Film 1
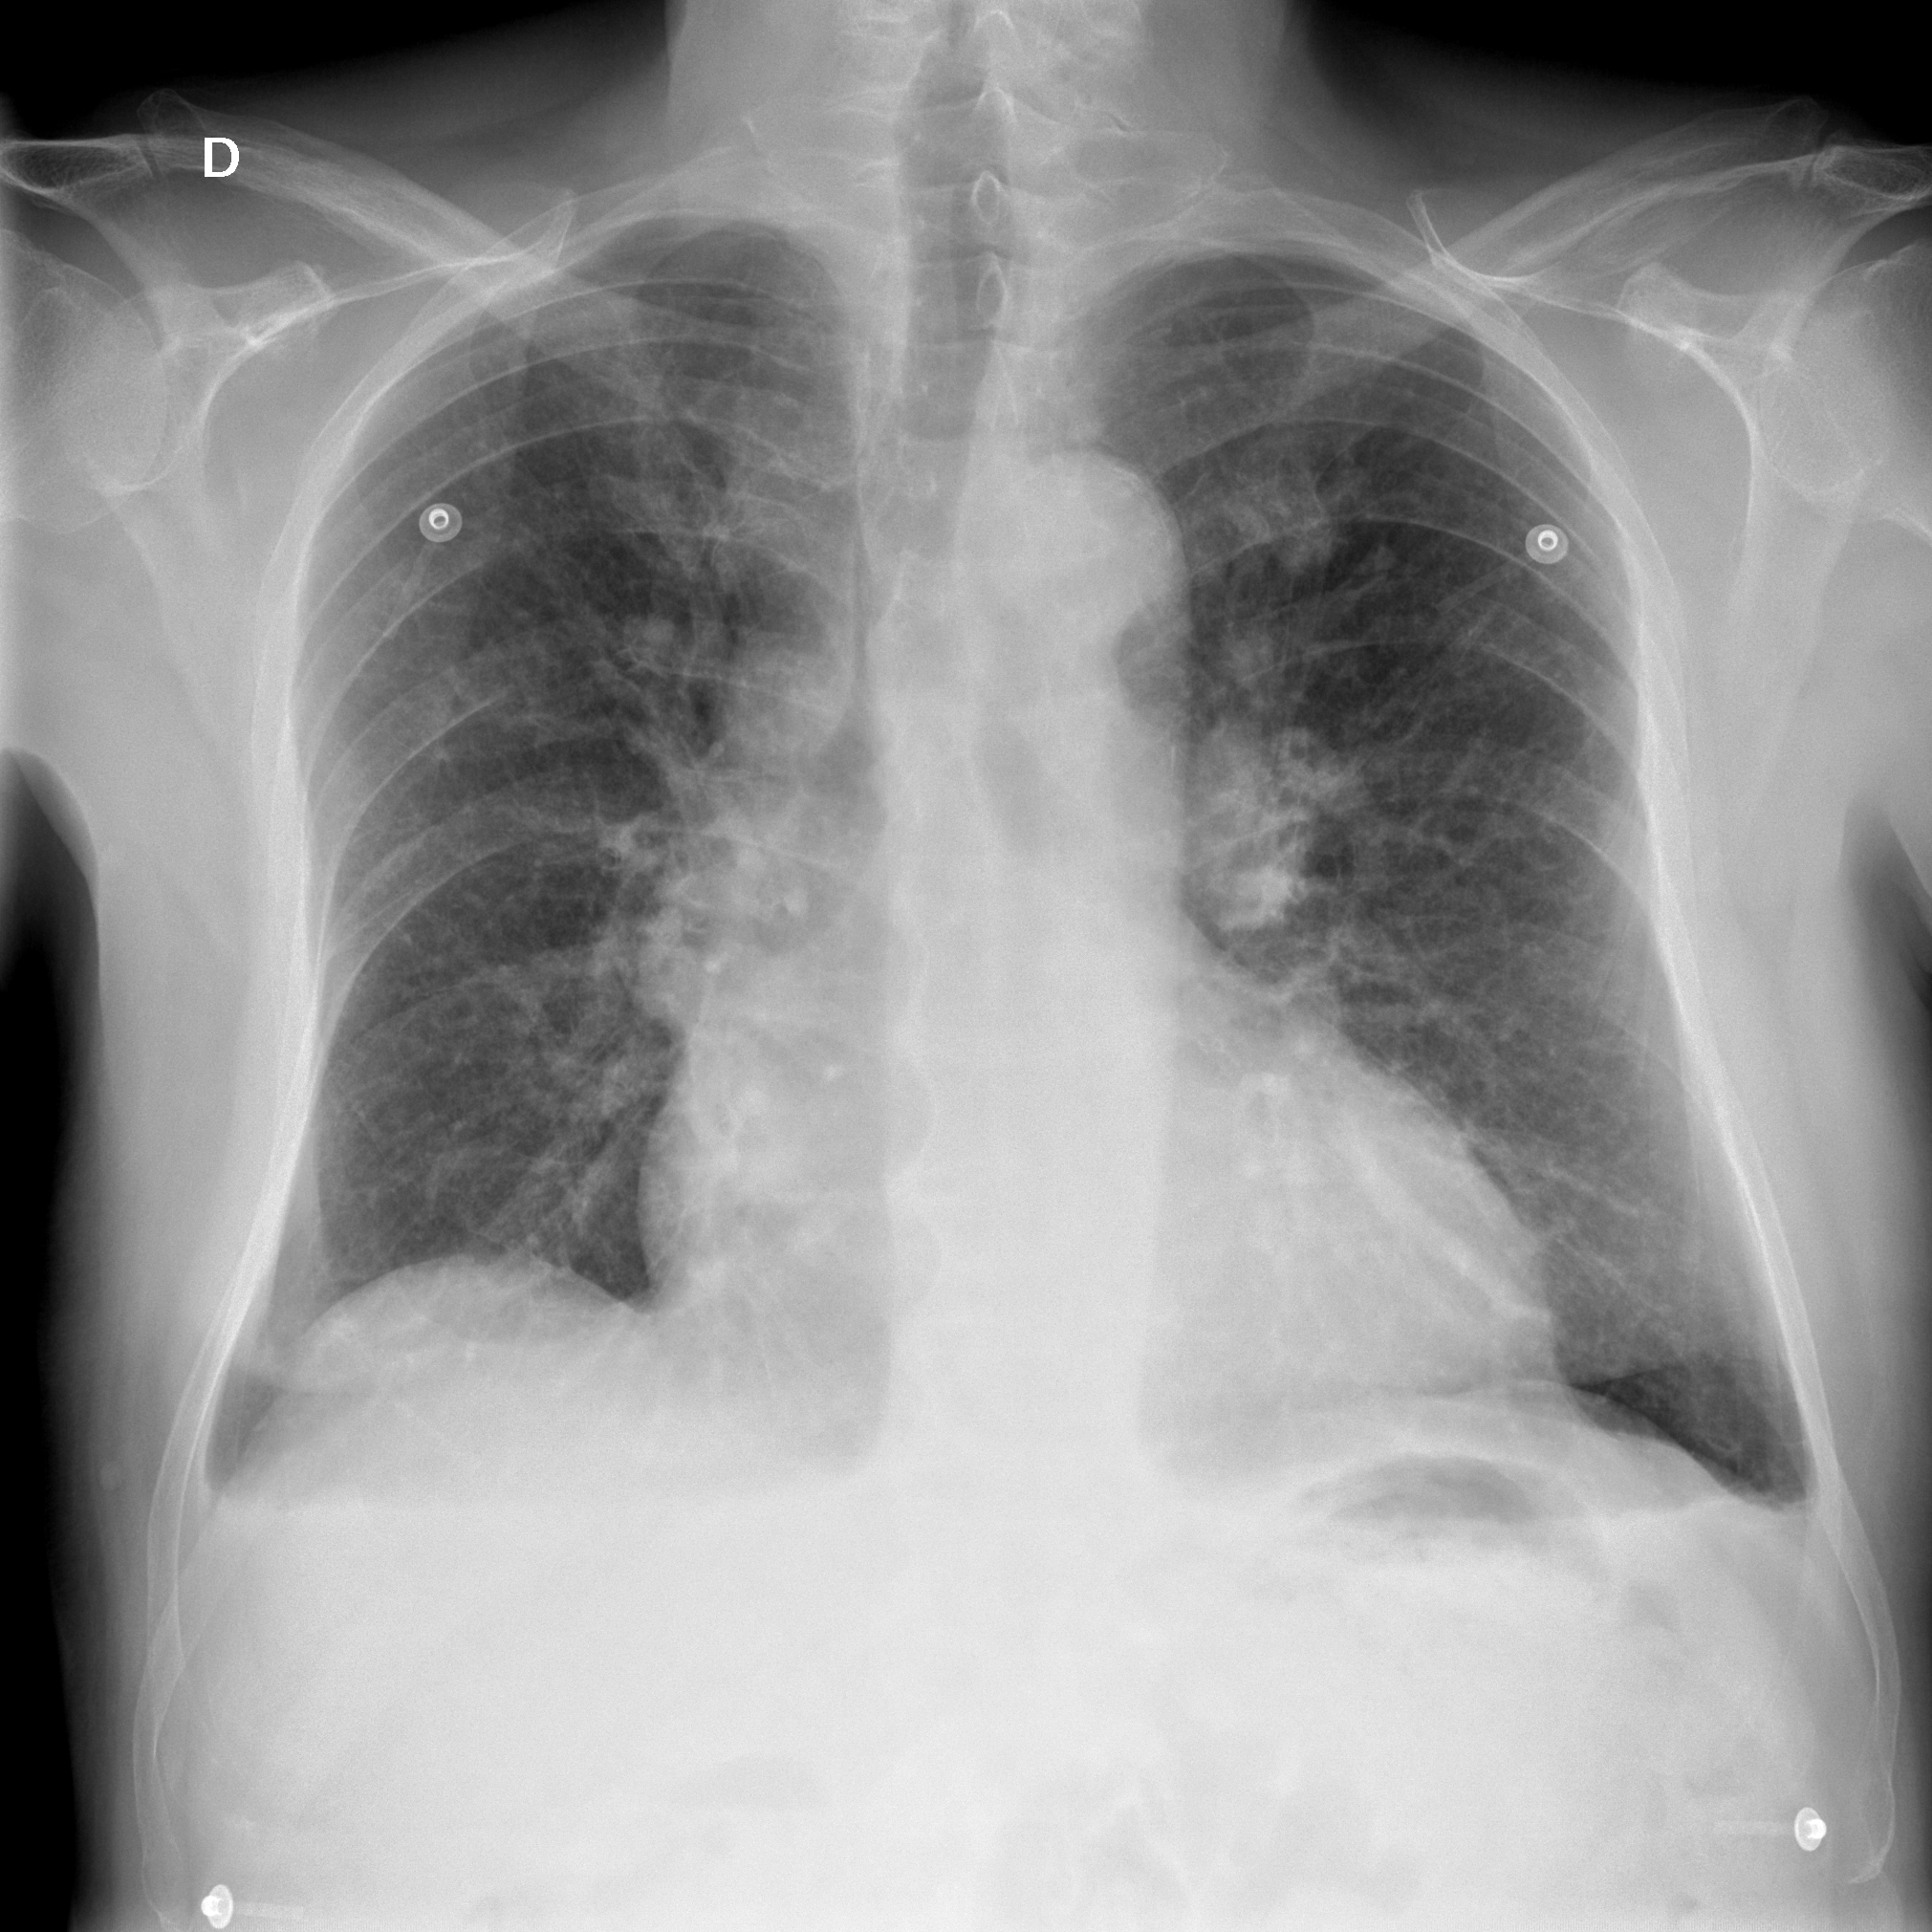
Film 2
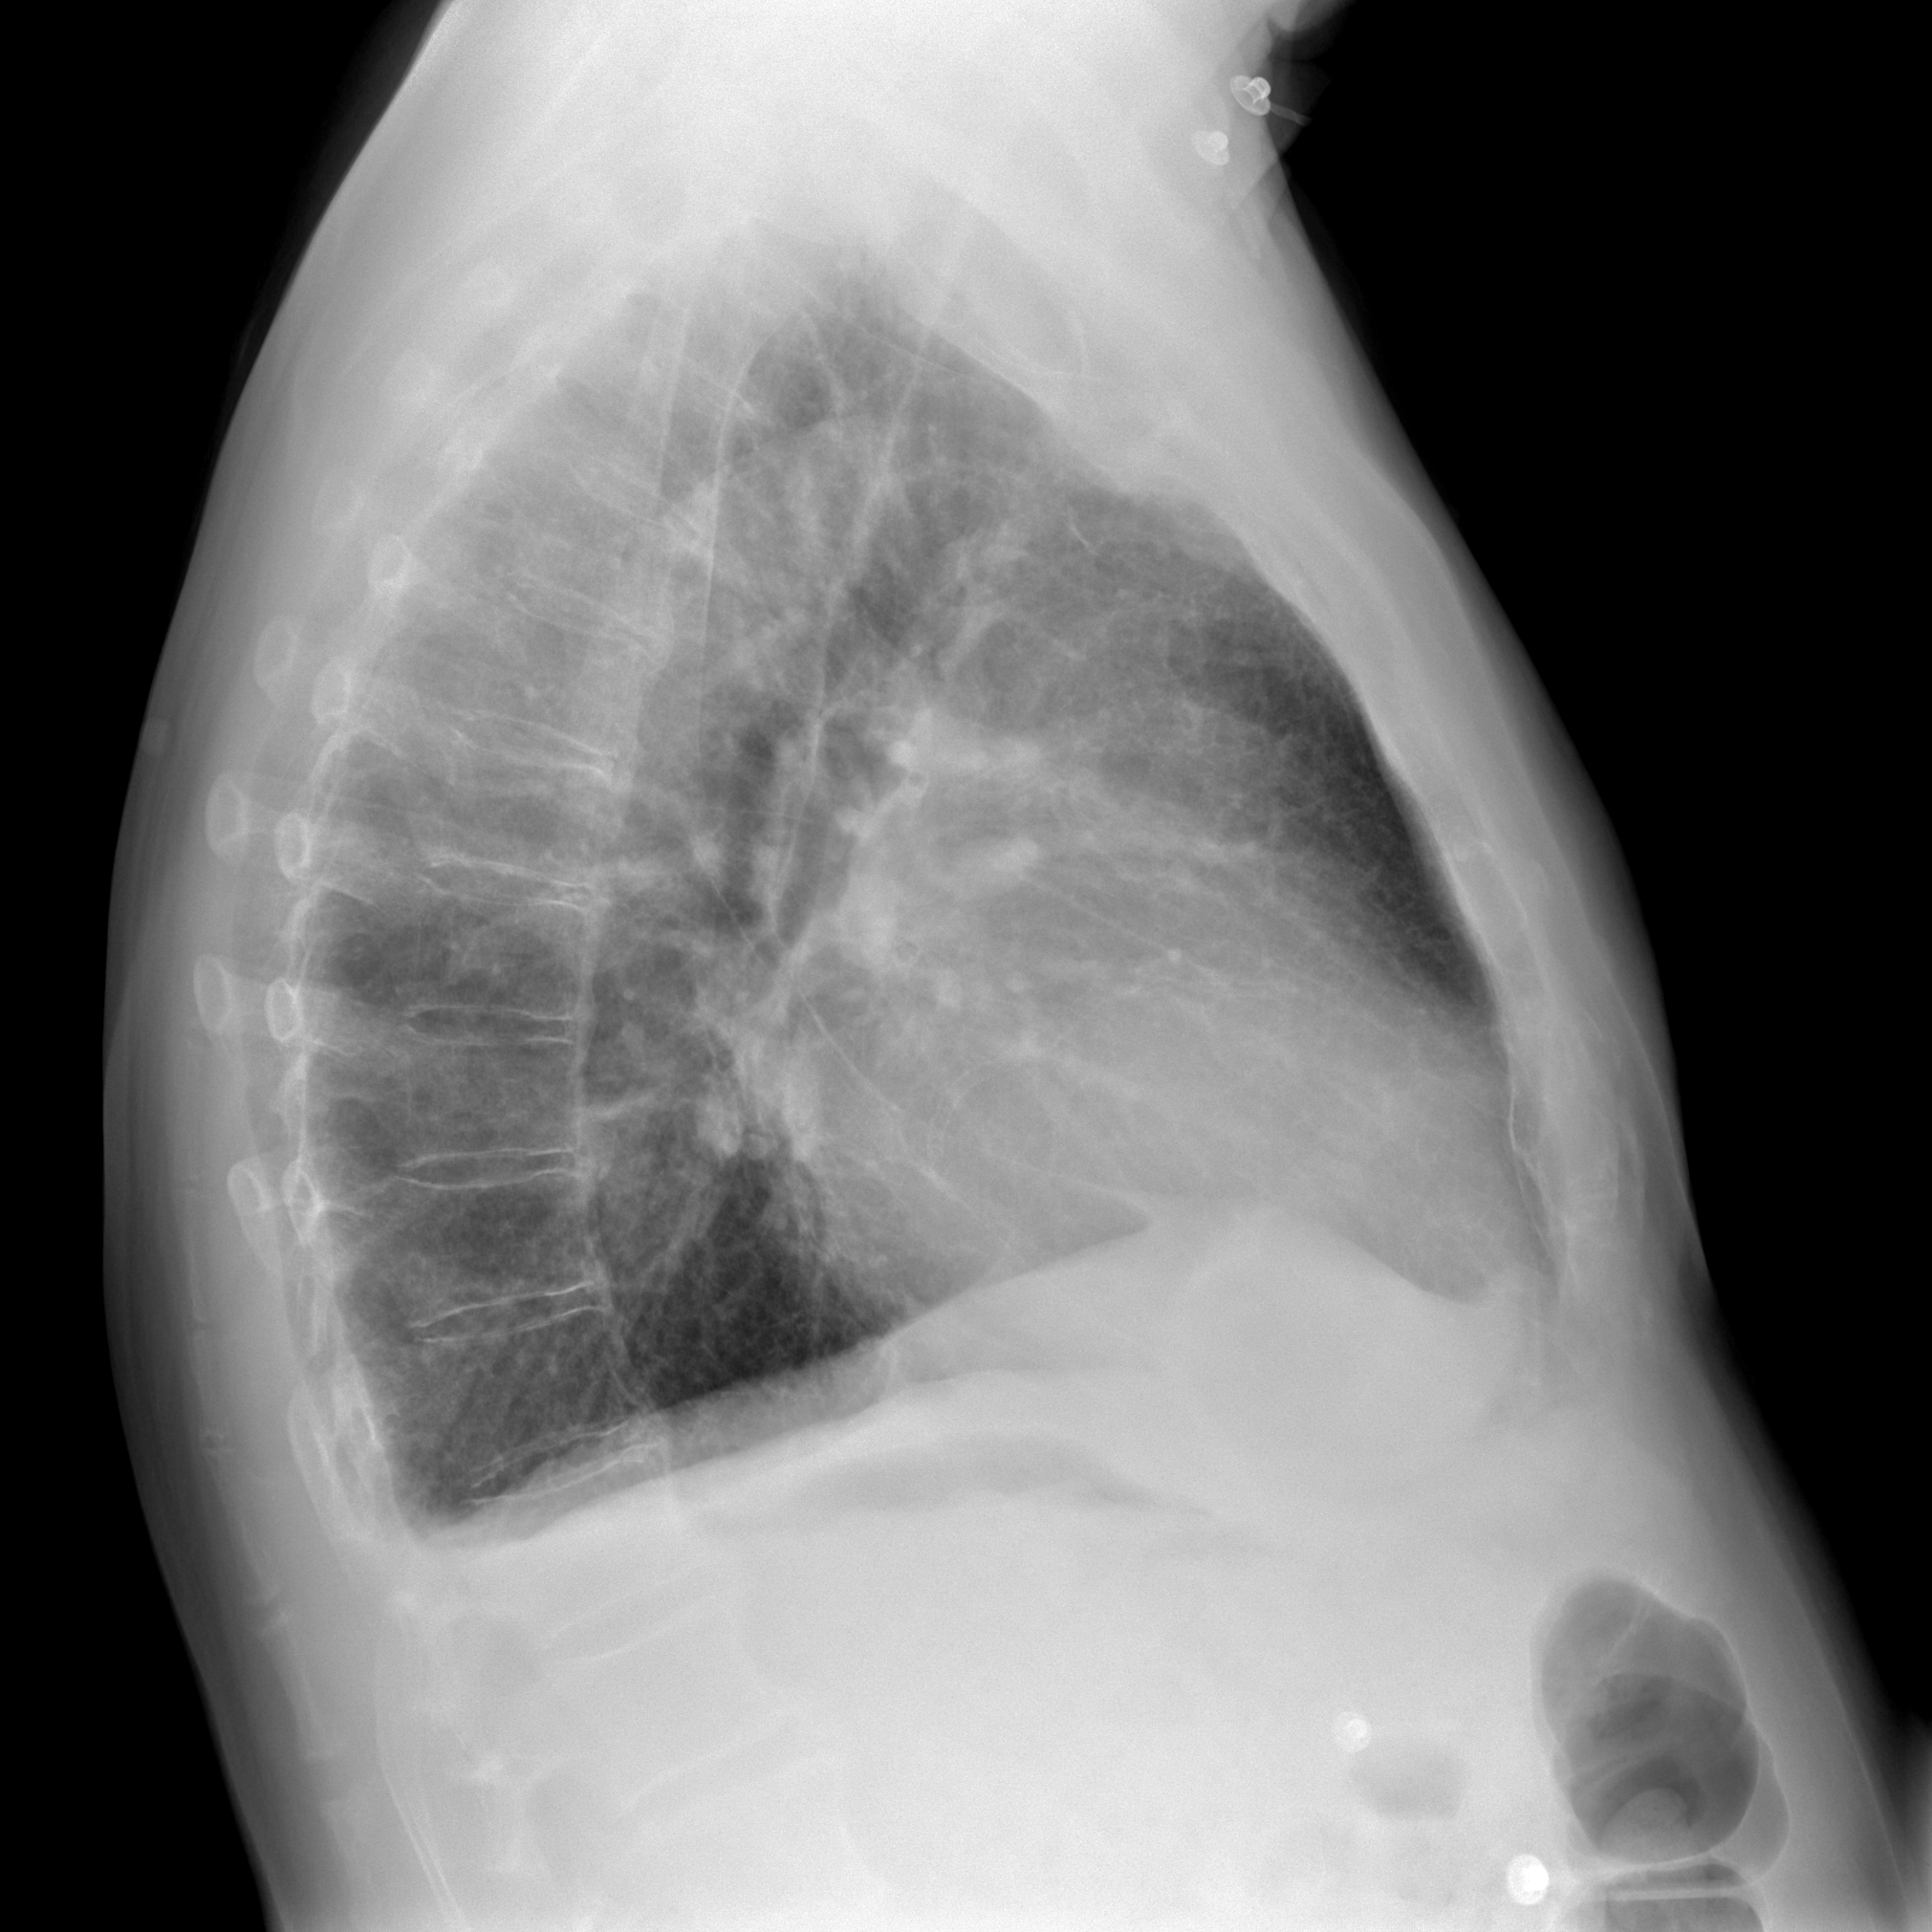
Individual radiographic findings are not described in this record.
Chest X-ray, two images: PA (Film 1), lateral (Film 2).
The patient's COVID-19 swab test came back negative.
A radiological abnormality was recorded.